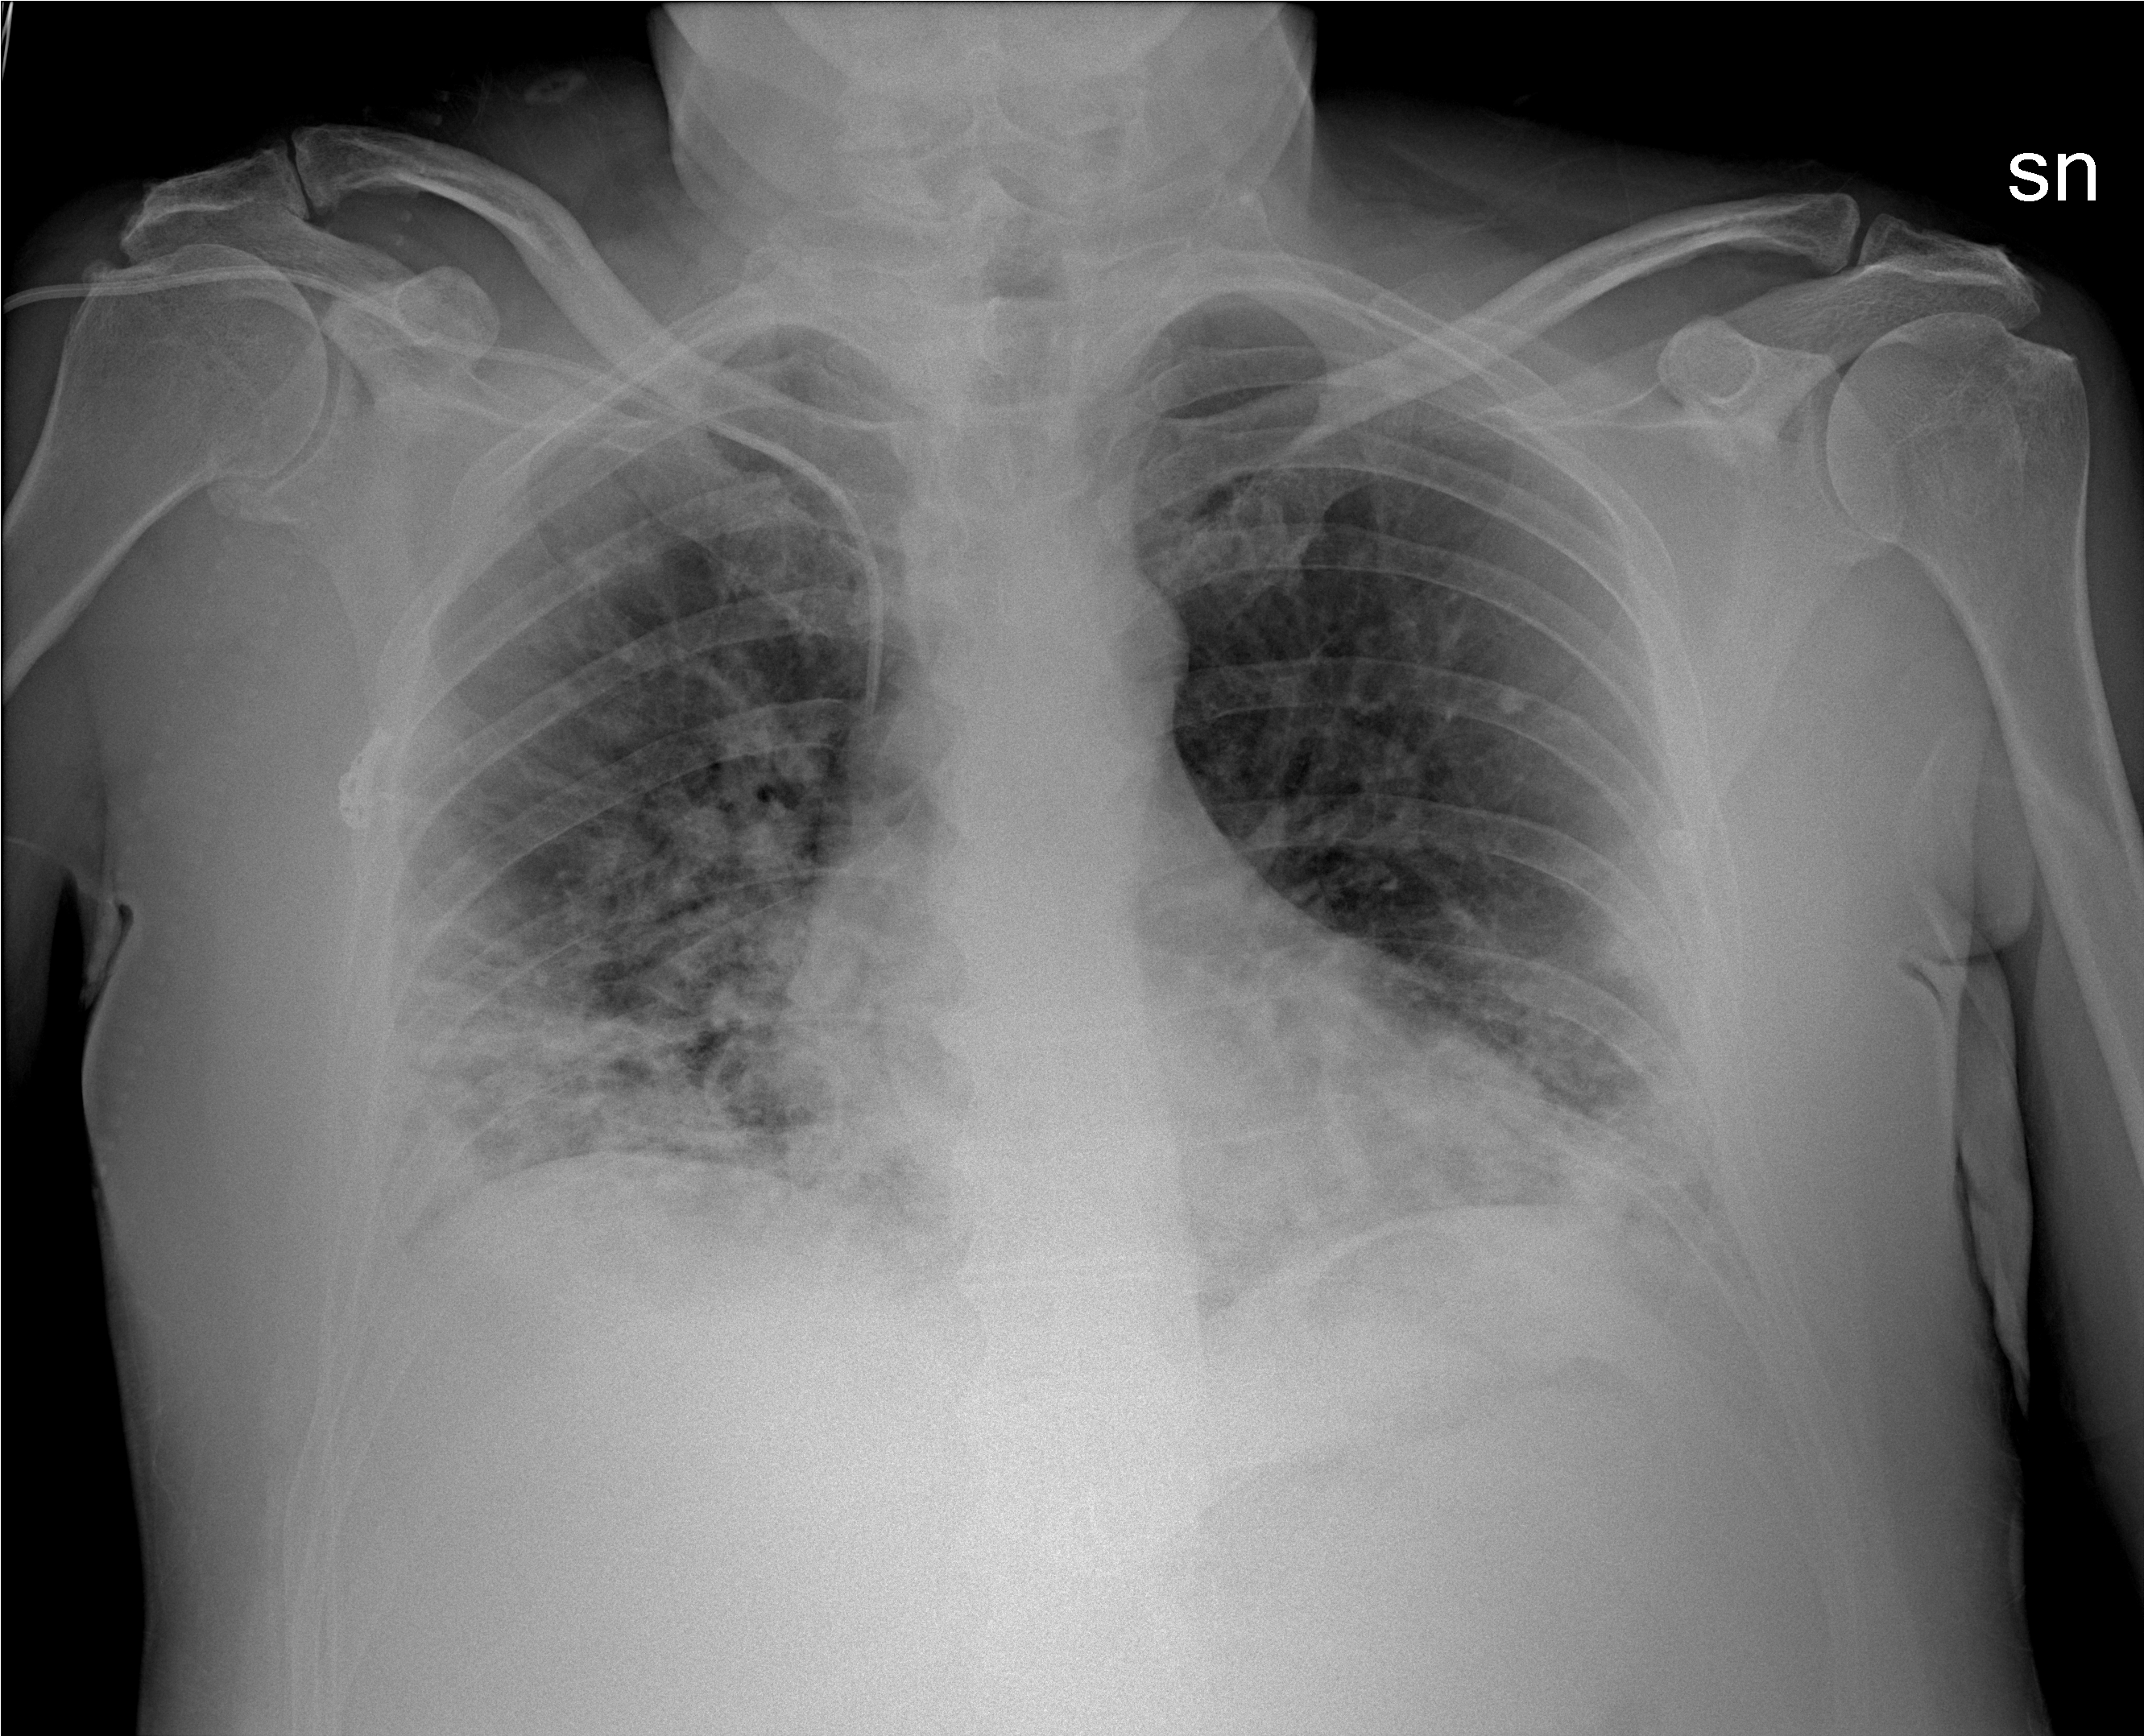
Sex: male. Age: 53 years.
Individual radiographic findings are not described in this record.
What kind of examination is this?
Radiograph of the thorax, anteroposterior (AP) projection.
A nasopharyngeal swab confirmed SARS-CoV-2 infection in this patient.
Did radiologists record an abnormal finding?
Yes. The examination was labelled abnormal by radiologists.